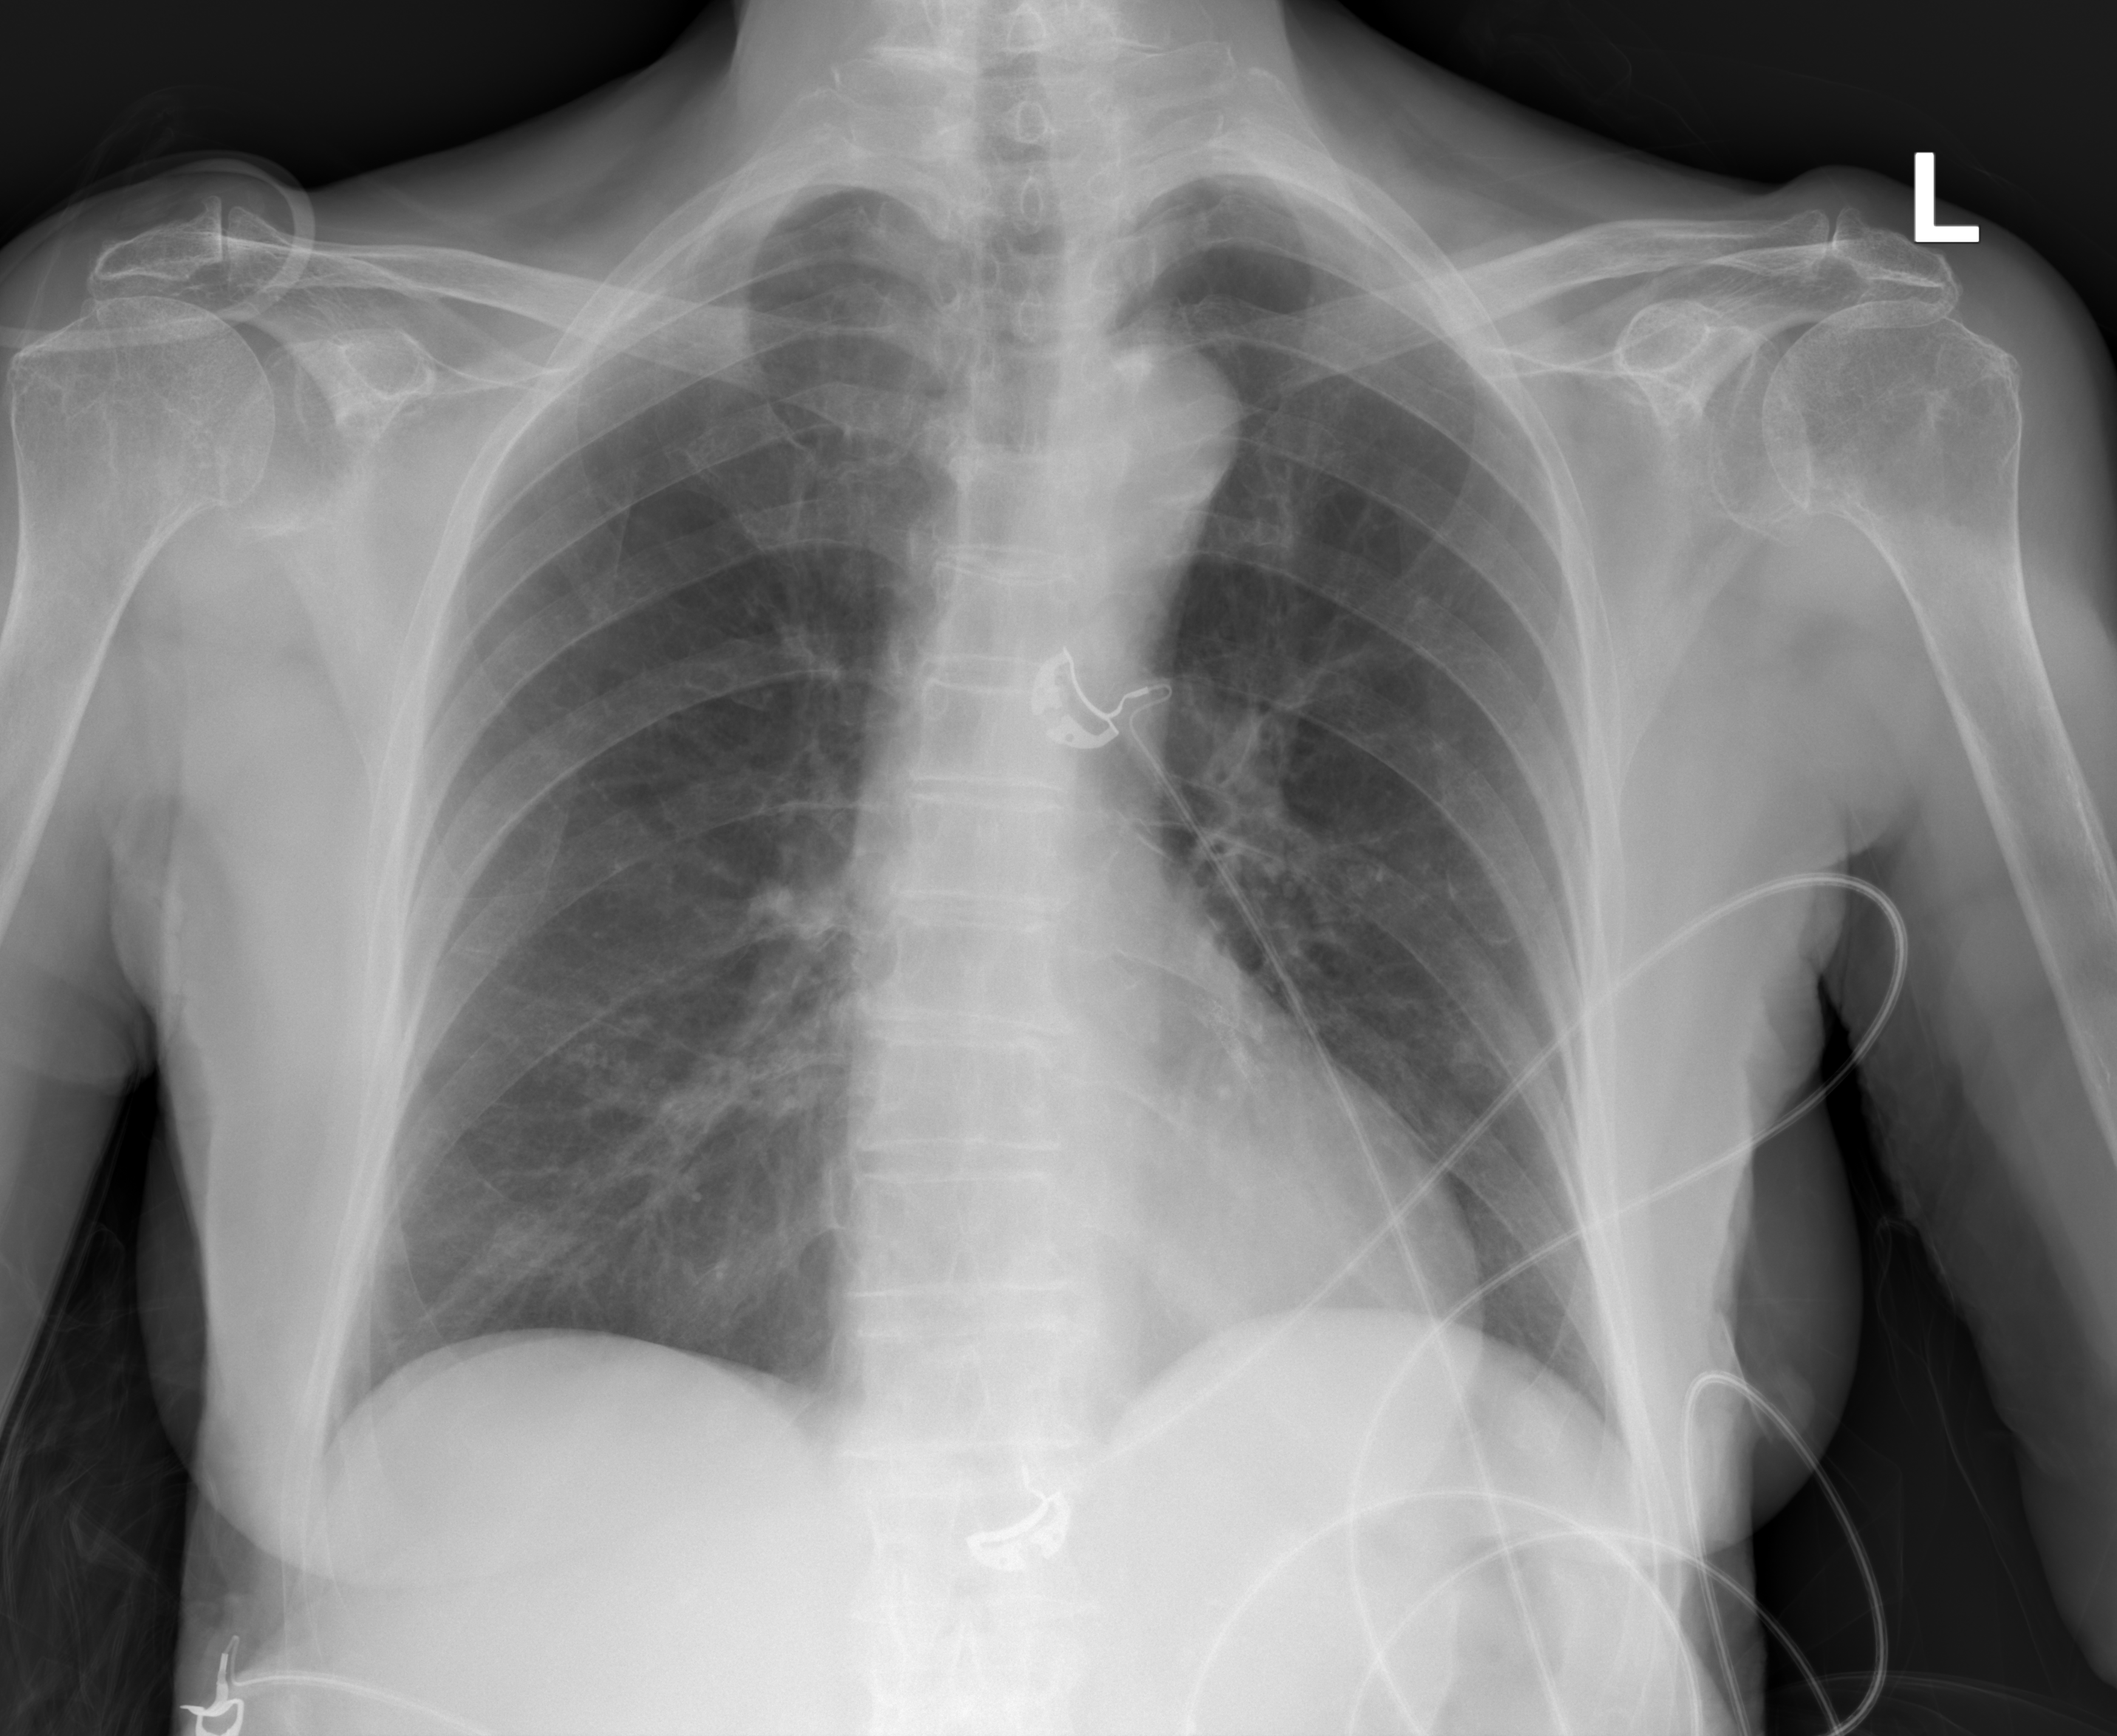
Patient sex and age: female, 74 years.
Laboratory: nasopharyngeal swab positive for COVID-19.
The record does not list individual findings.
Radiograph of the thorax, anteroposterior (AP) projection.
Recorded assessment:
Radiological finding recorded.